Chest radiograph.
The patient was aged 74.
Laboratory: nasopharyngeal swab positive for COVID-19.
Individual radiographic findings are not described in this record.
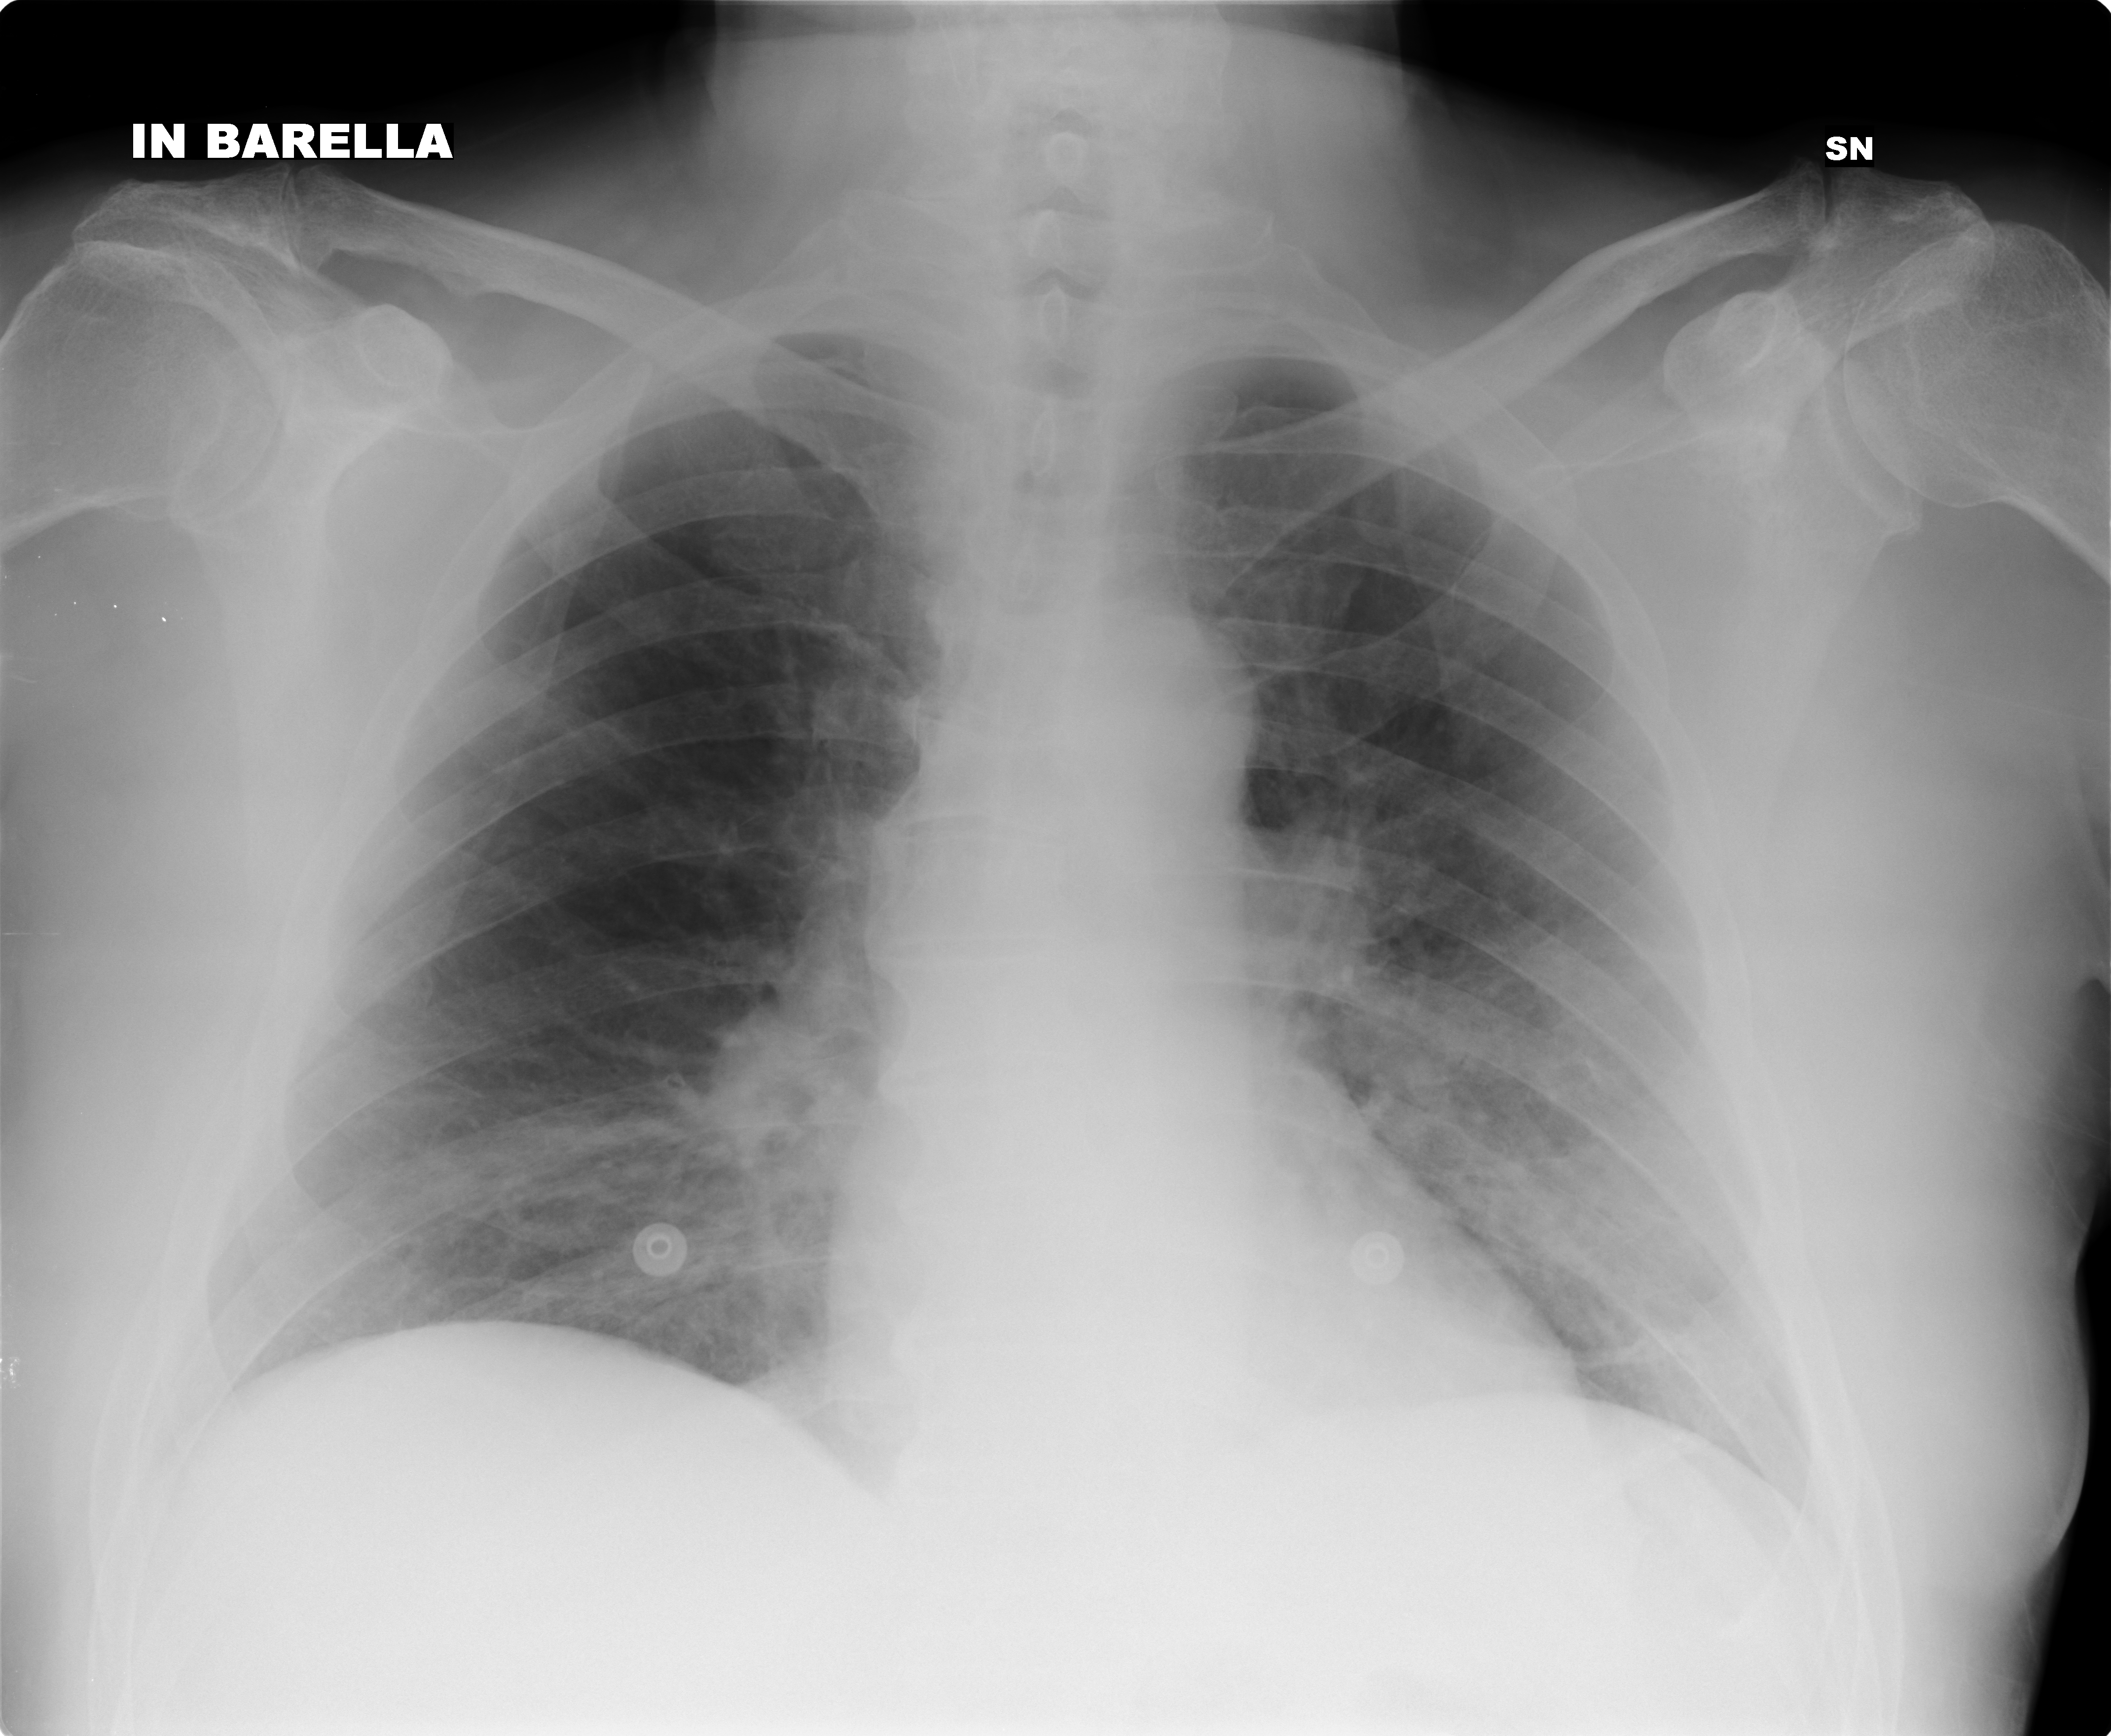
{
  "sex": "male",
  "radiologist_review": "abnormal finding present"
}